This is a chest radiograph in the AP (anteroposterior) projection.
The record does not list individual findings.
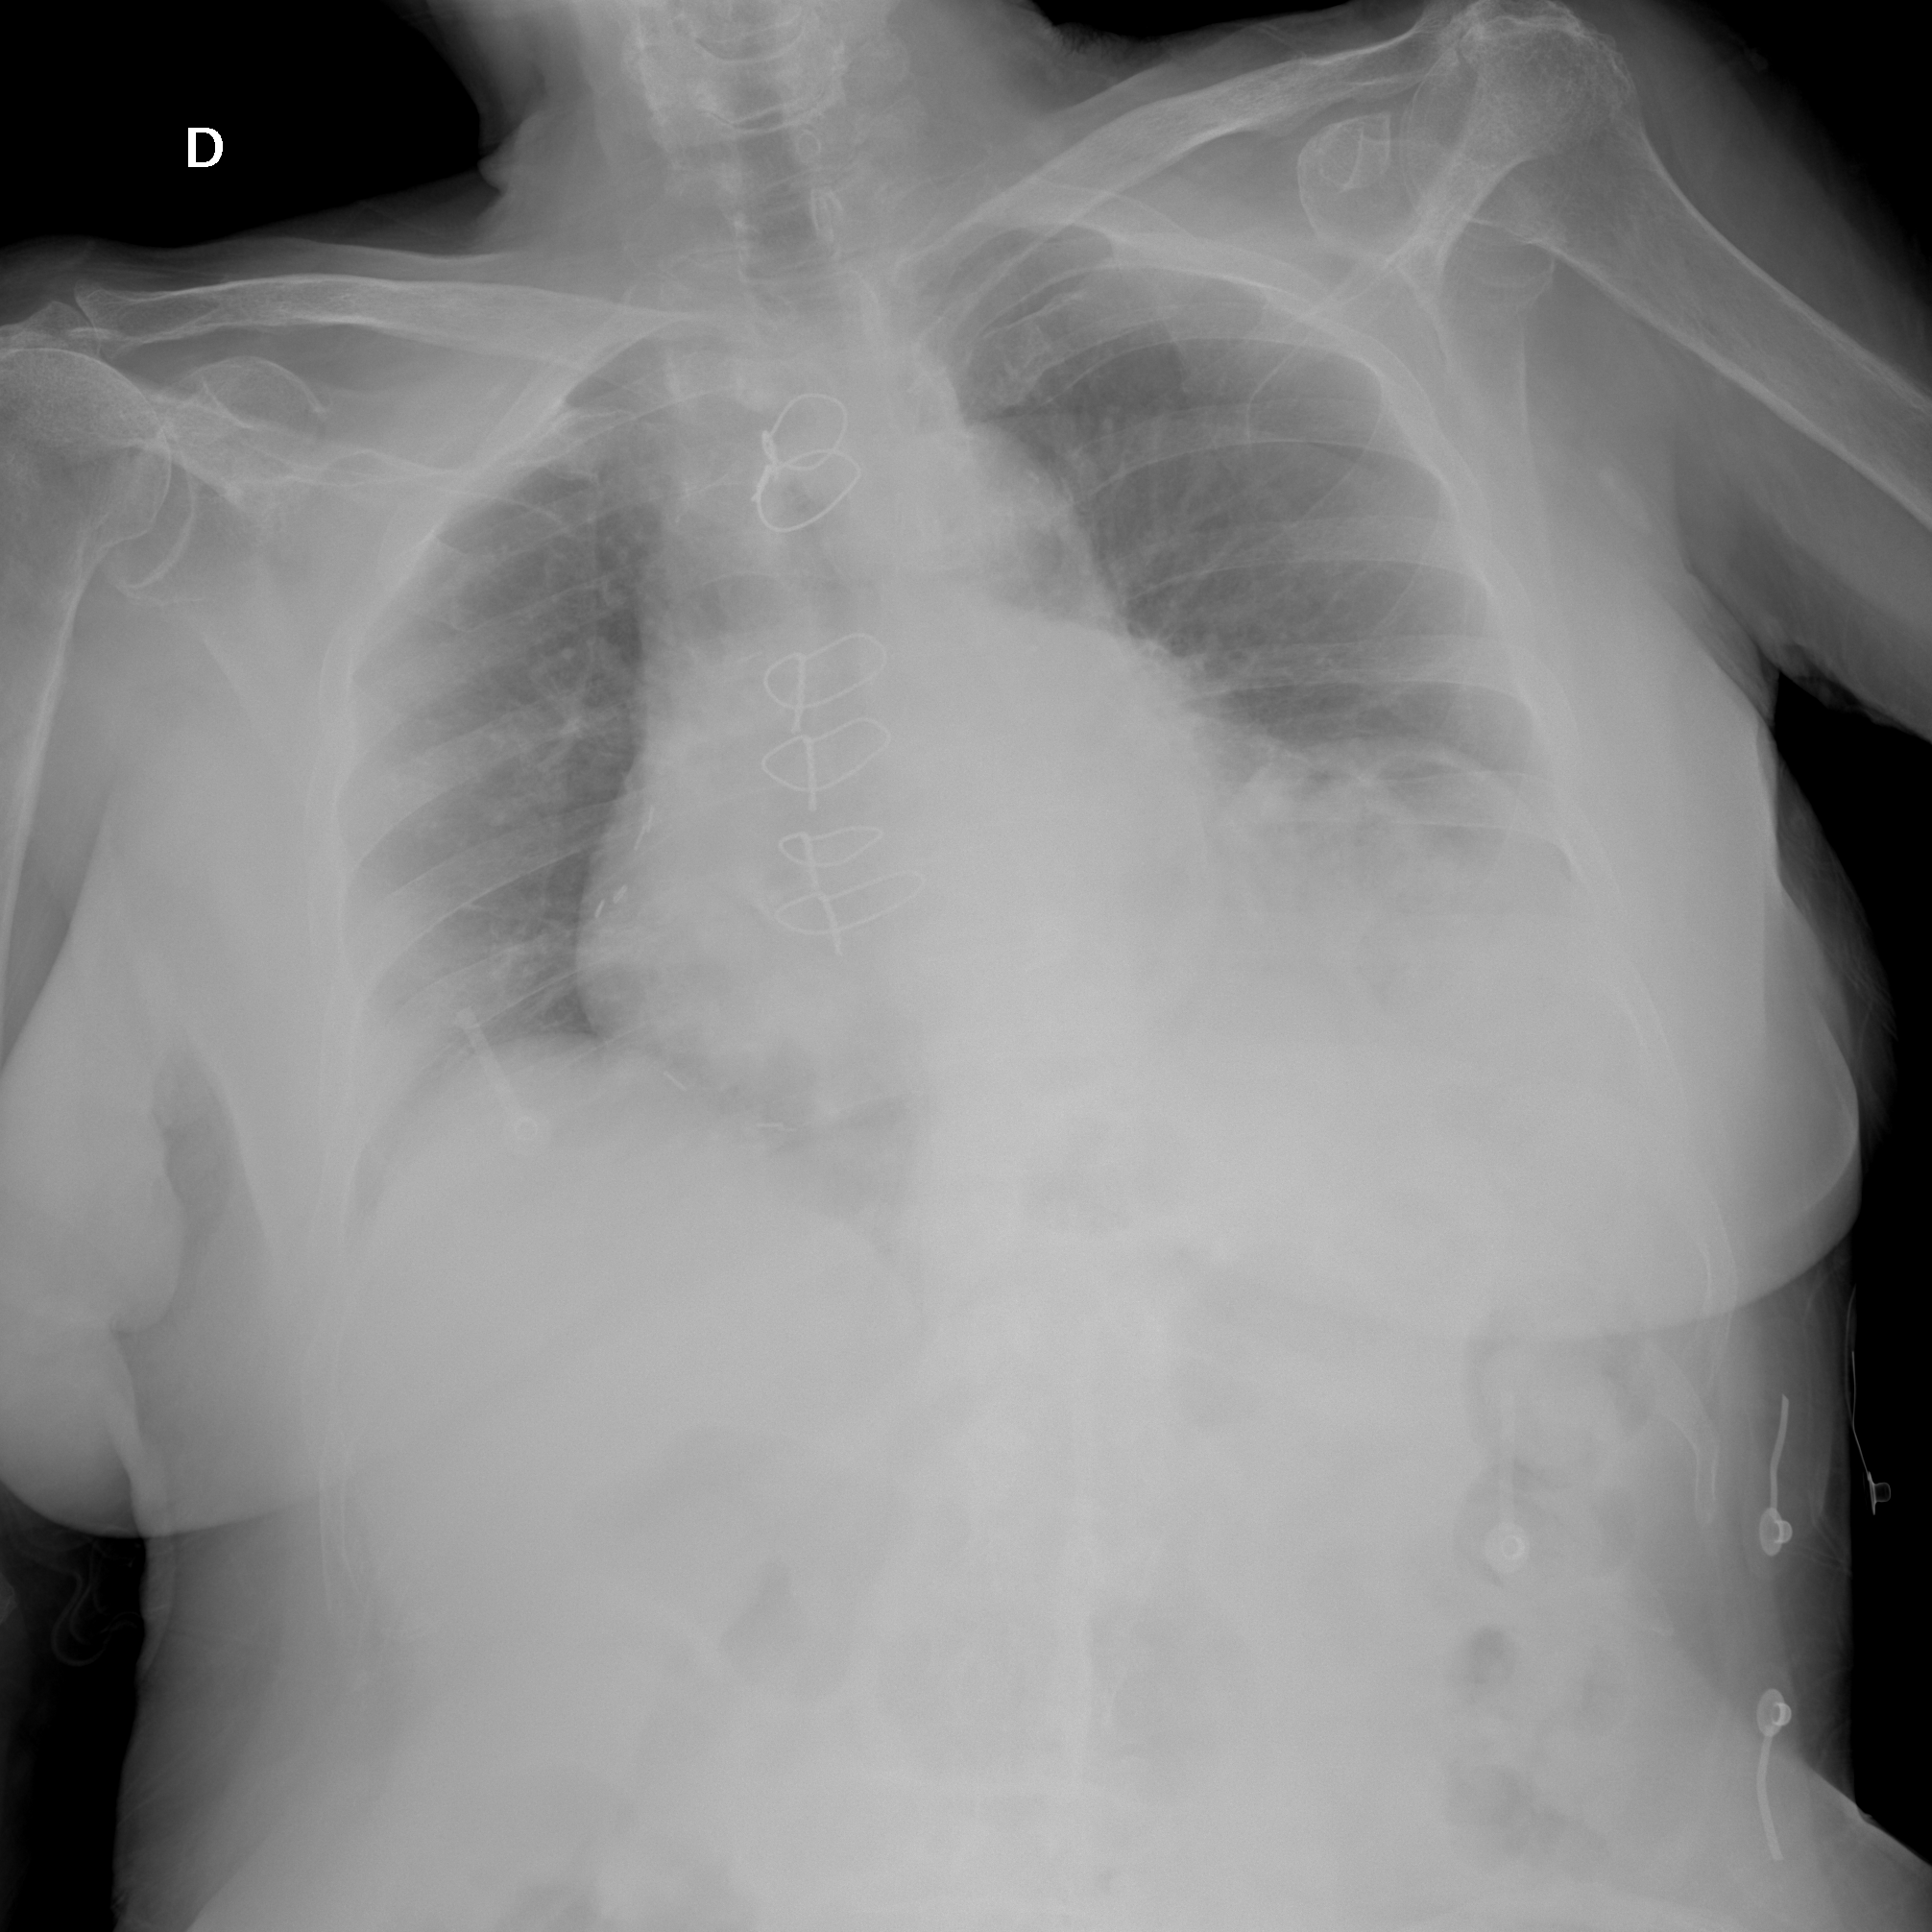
The patient's COVID-19 swab test came back negative.
An abnormal finding was recorded.